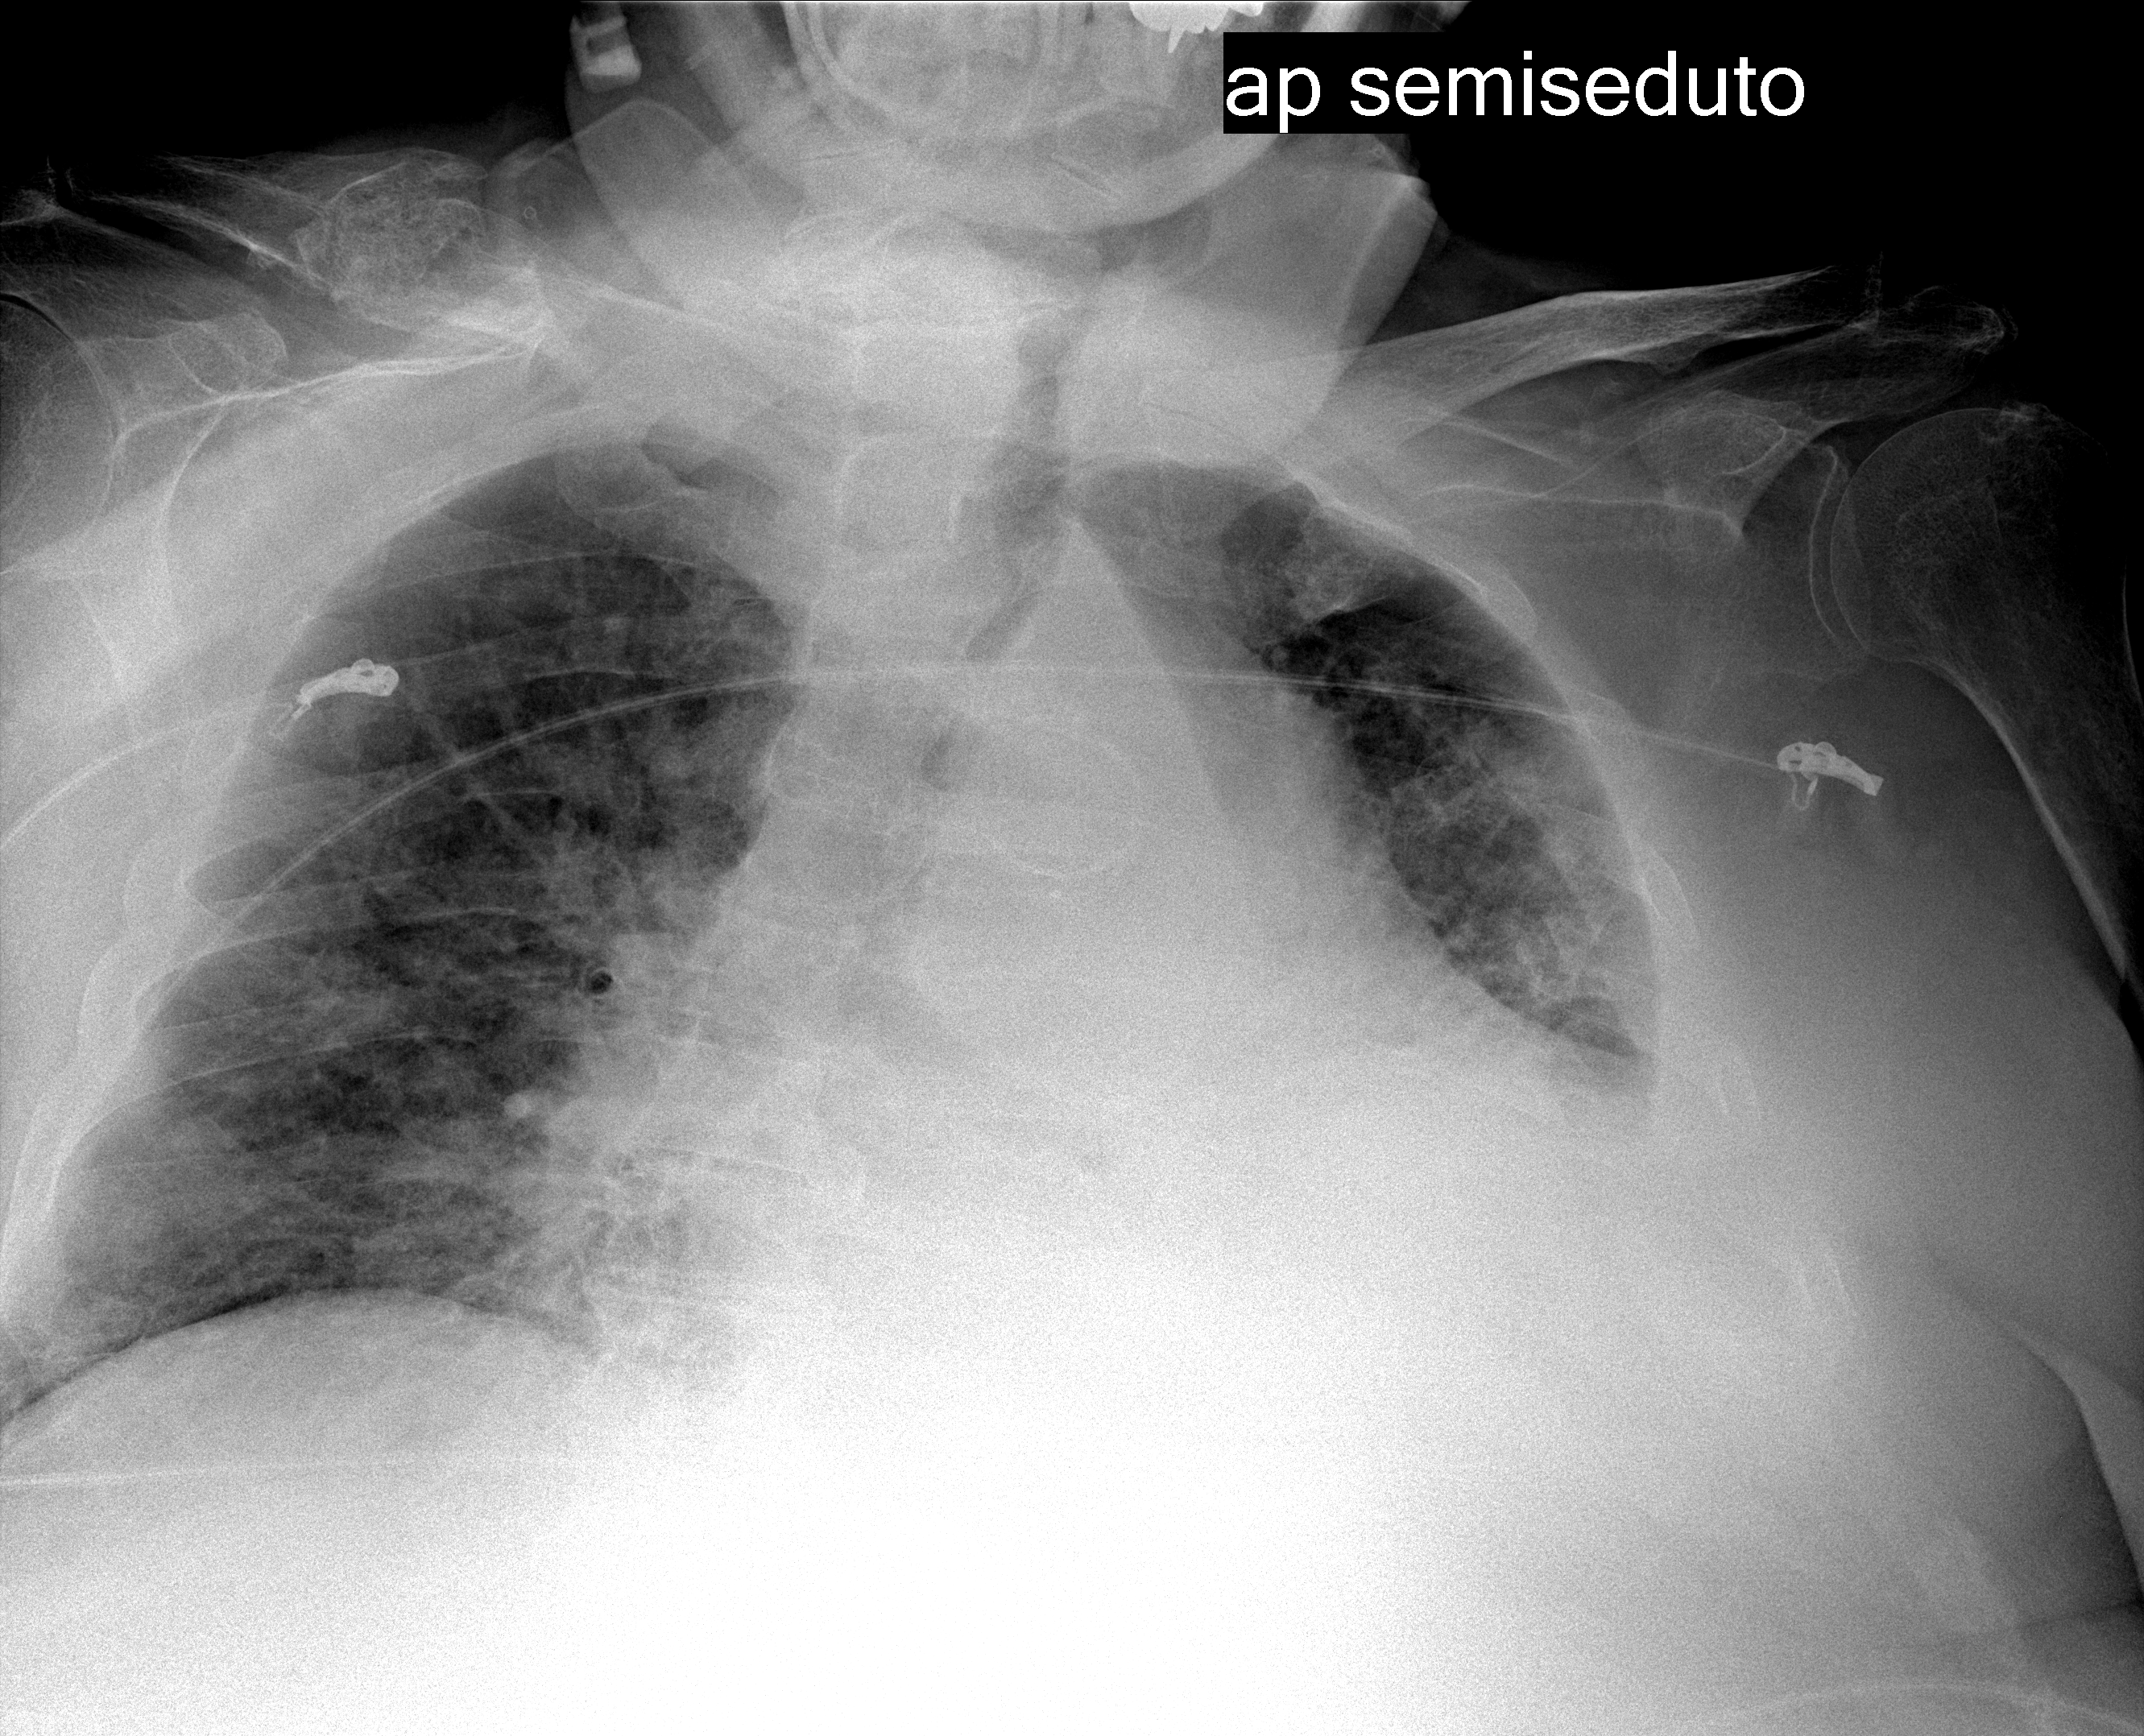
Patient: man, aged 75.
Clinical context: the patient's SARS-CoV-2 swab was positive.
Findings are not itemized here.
Chest radiograph, anteroposterior (AP) view.
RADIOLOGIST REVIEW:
Radiological finding recorded.